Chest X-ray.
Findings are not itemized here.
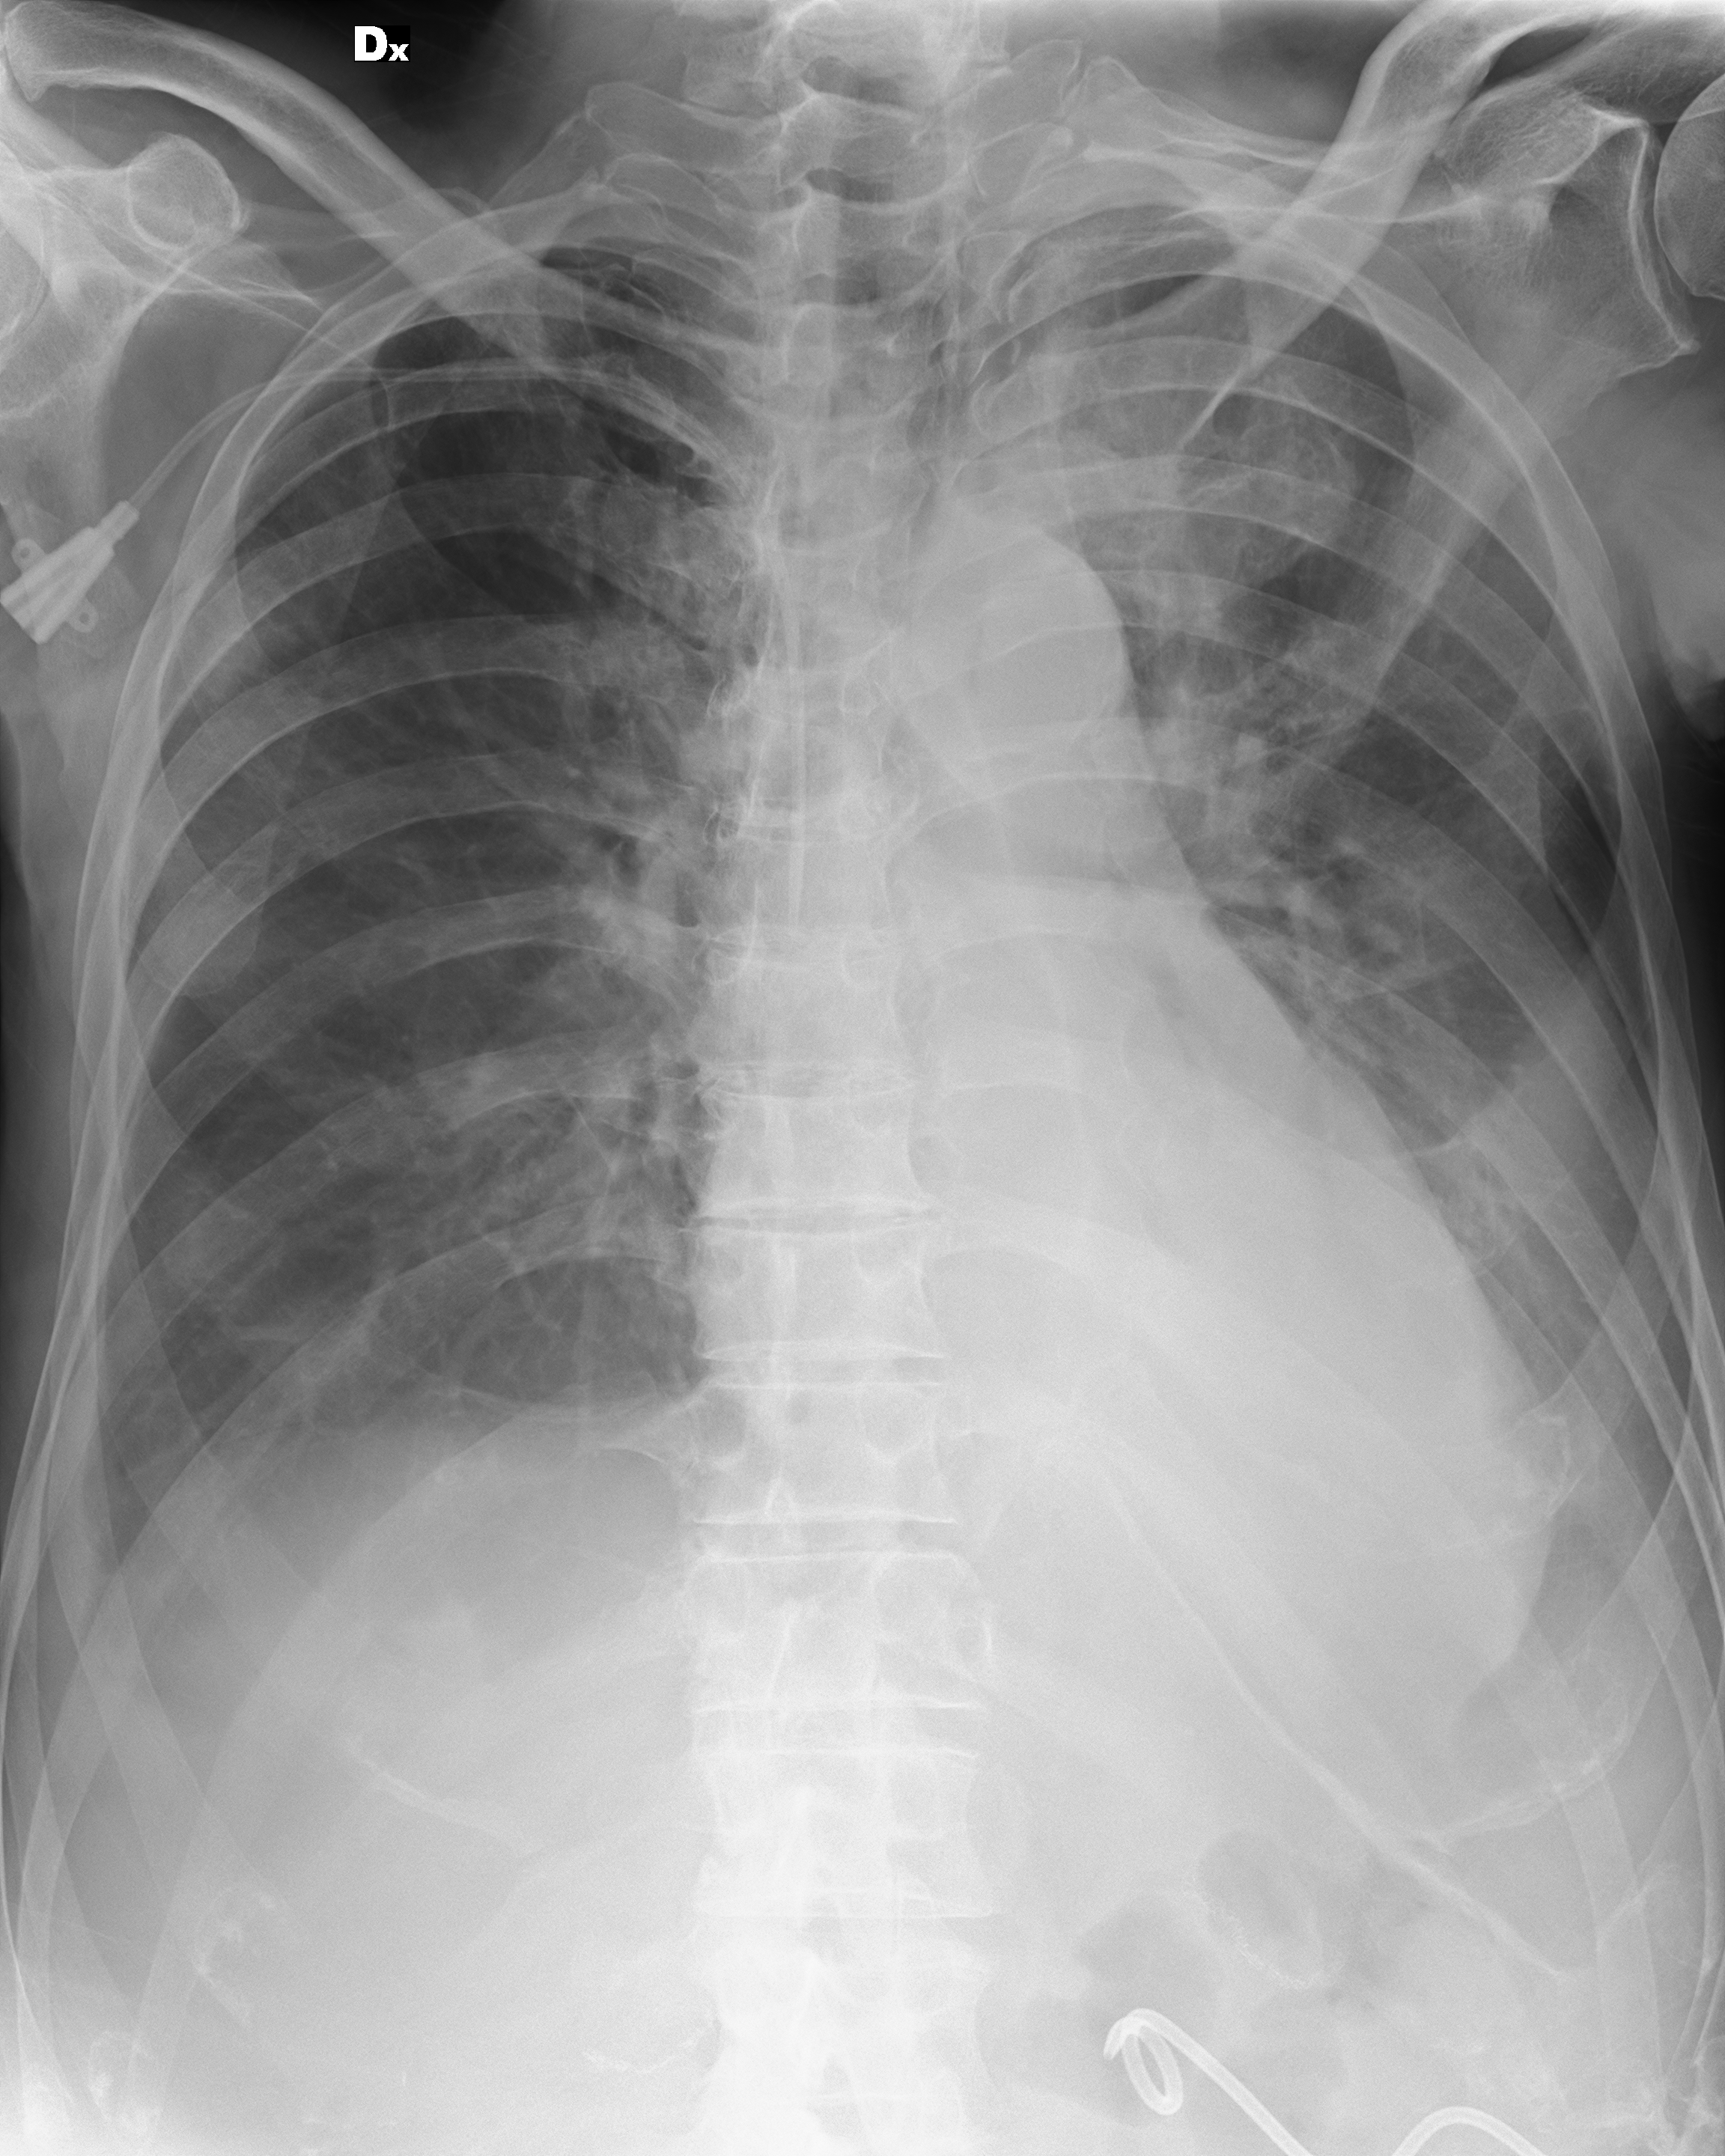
LABORATORY (SARS-CoV-2, nasopharyngeal swab):
Positive (virus detected).